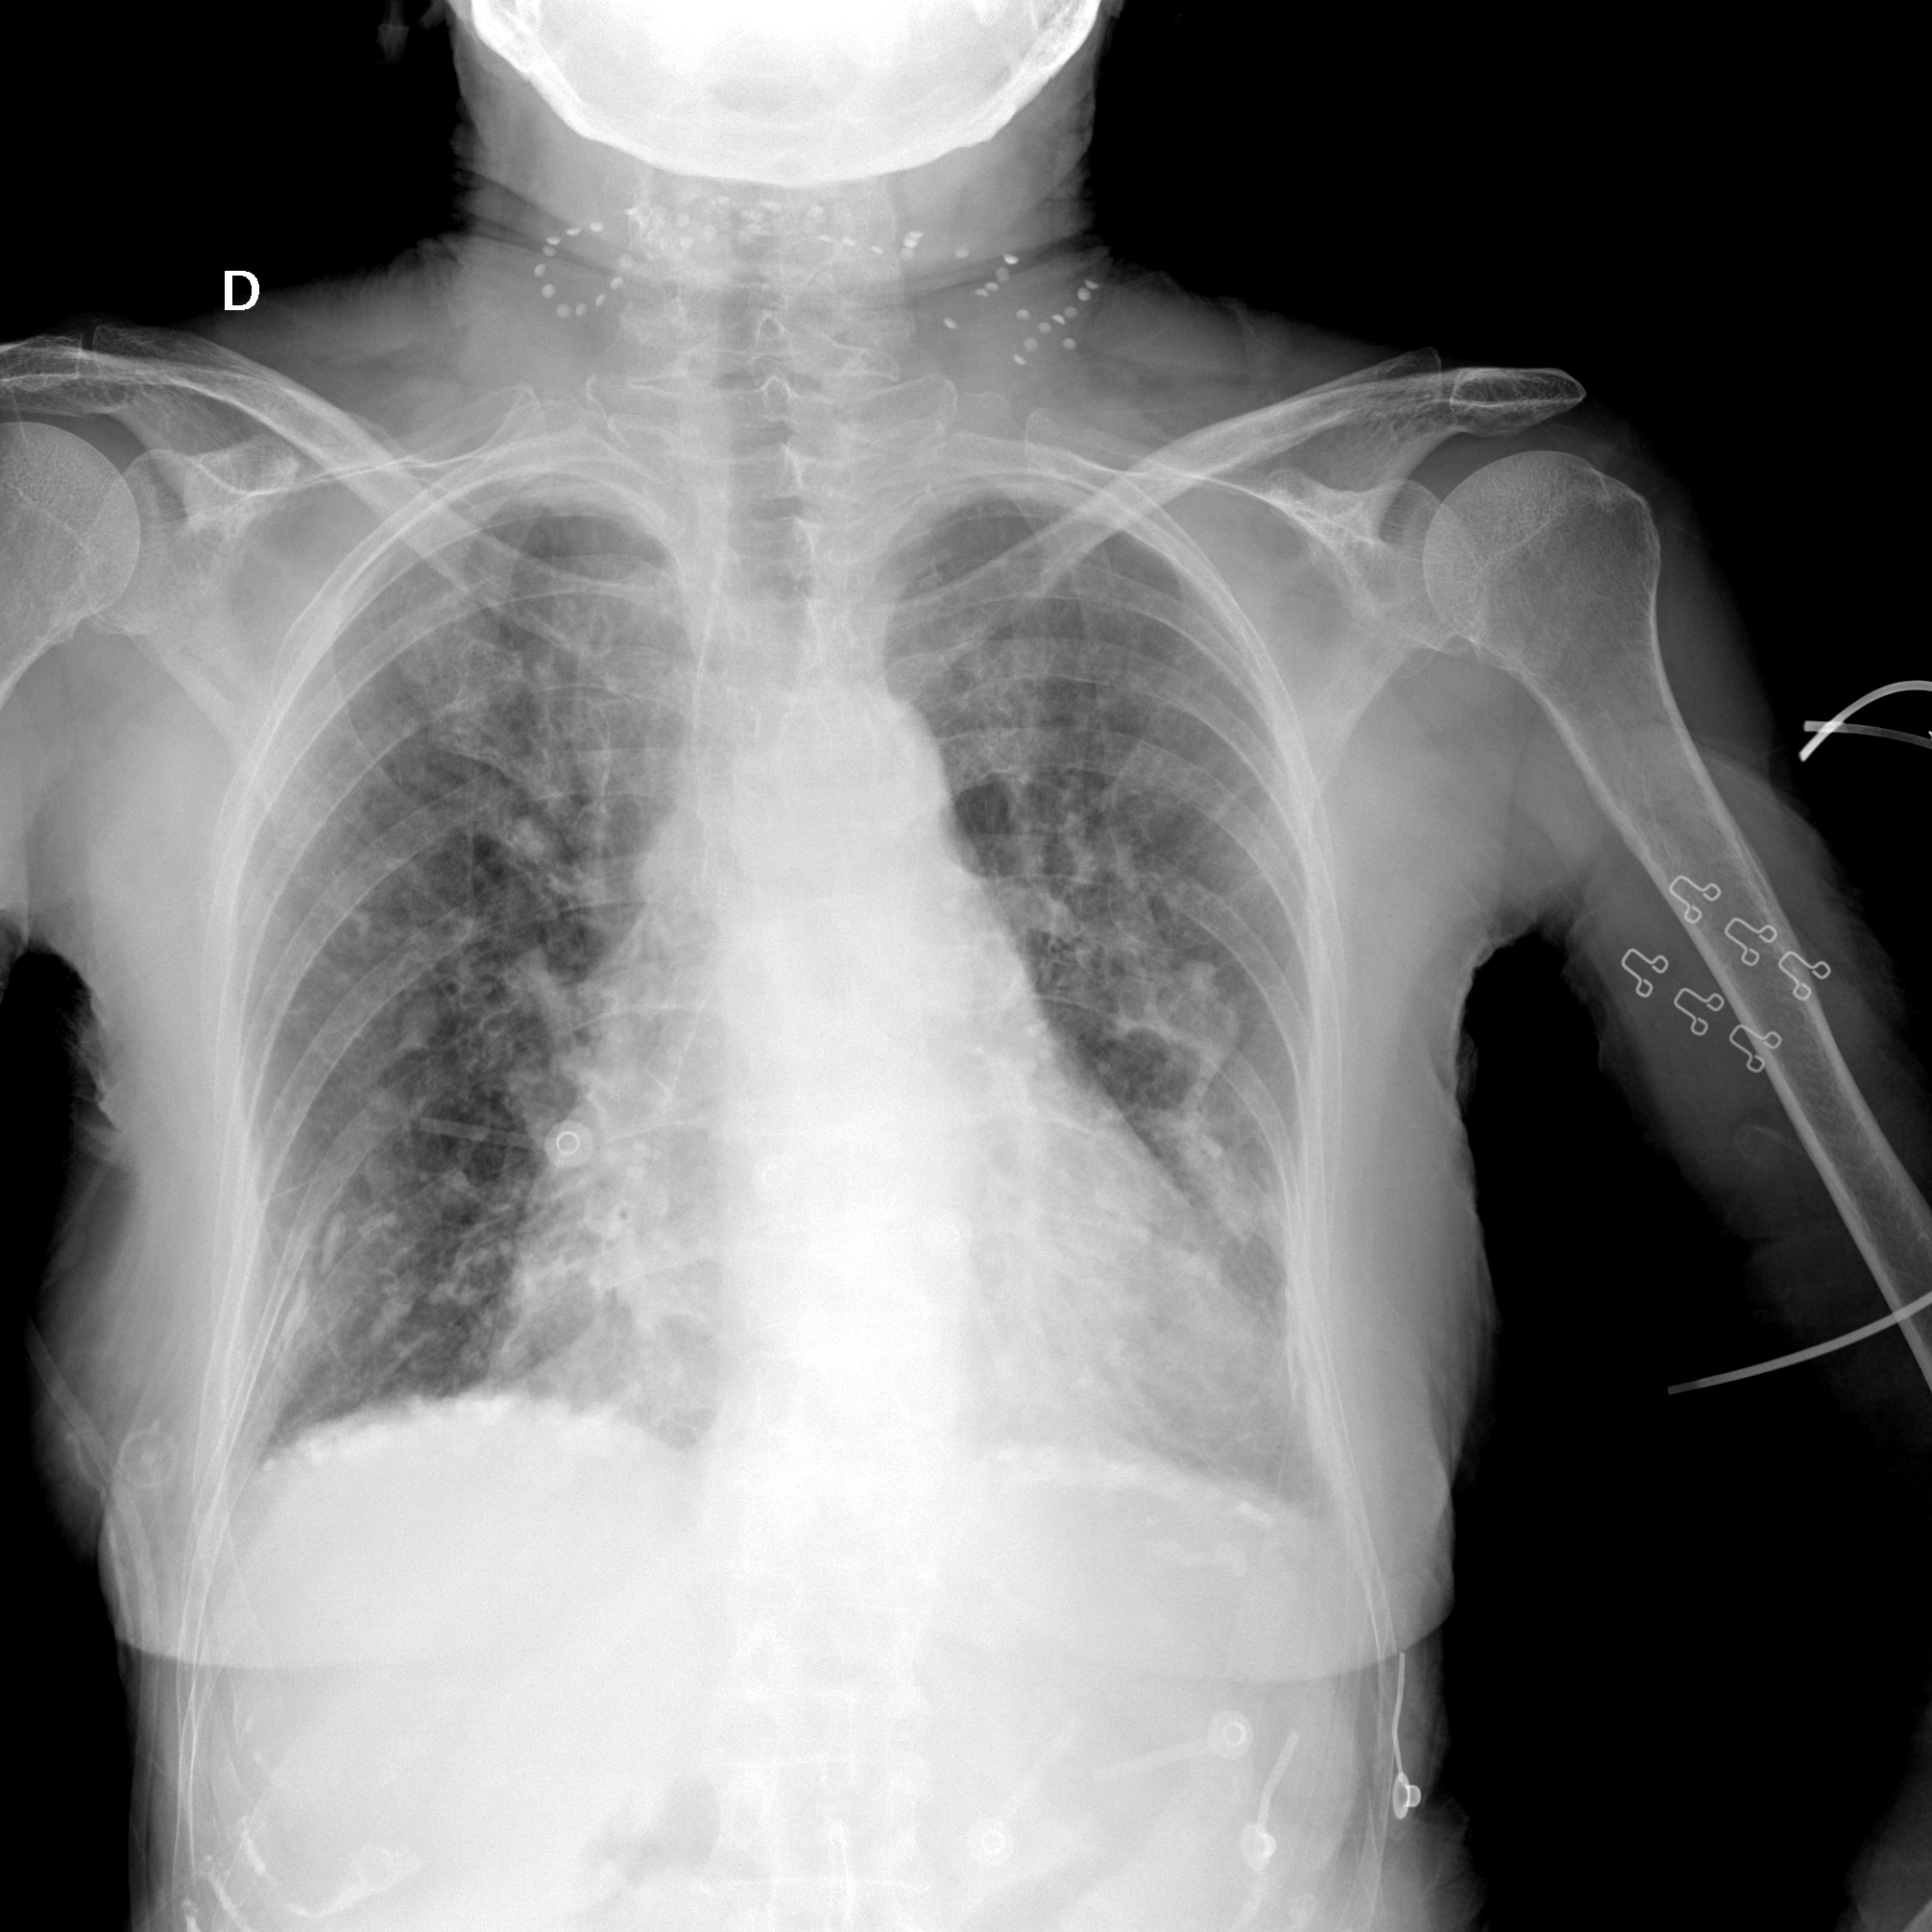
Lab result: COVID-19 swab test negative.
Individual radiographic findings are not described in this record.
Radiograph of the thorax, AP (anteroposterior) projection.
The examination was labelled abnormal.